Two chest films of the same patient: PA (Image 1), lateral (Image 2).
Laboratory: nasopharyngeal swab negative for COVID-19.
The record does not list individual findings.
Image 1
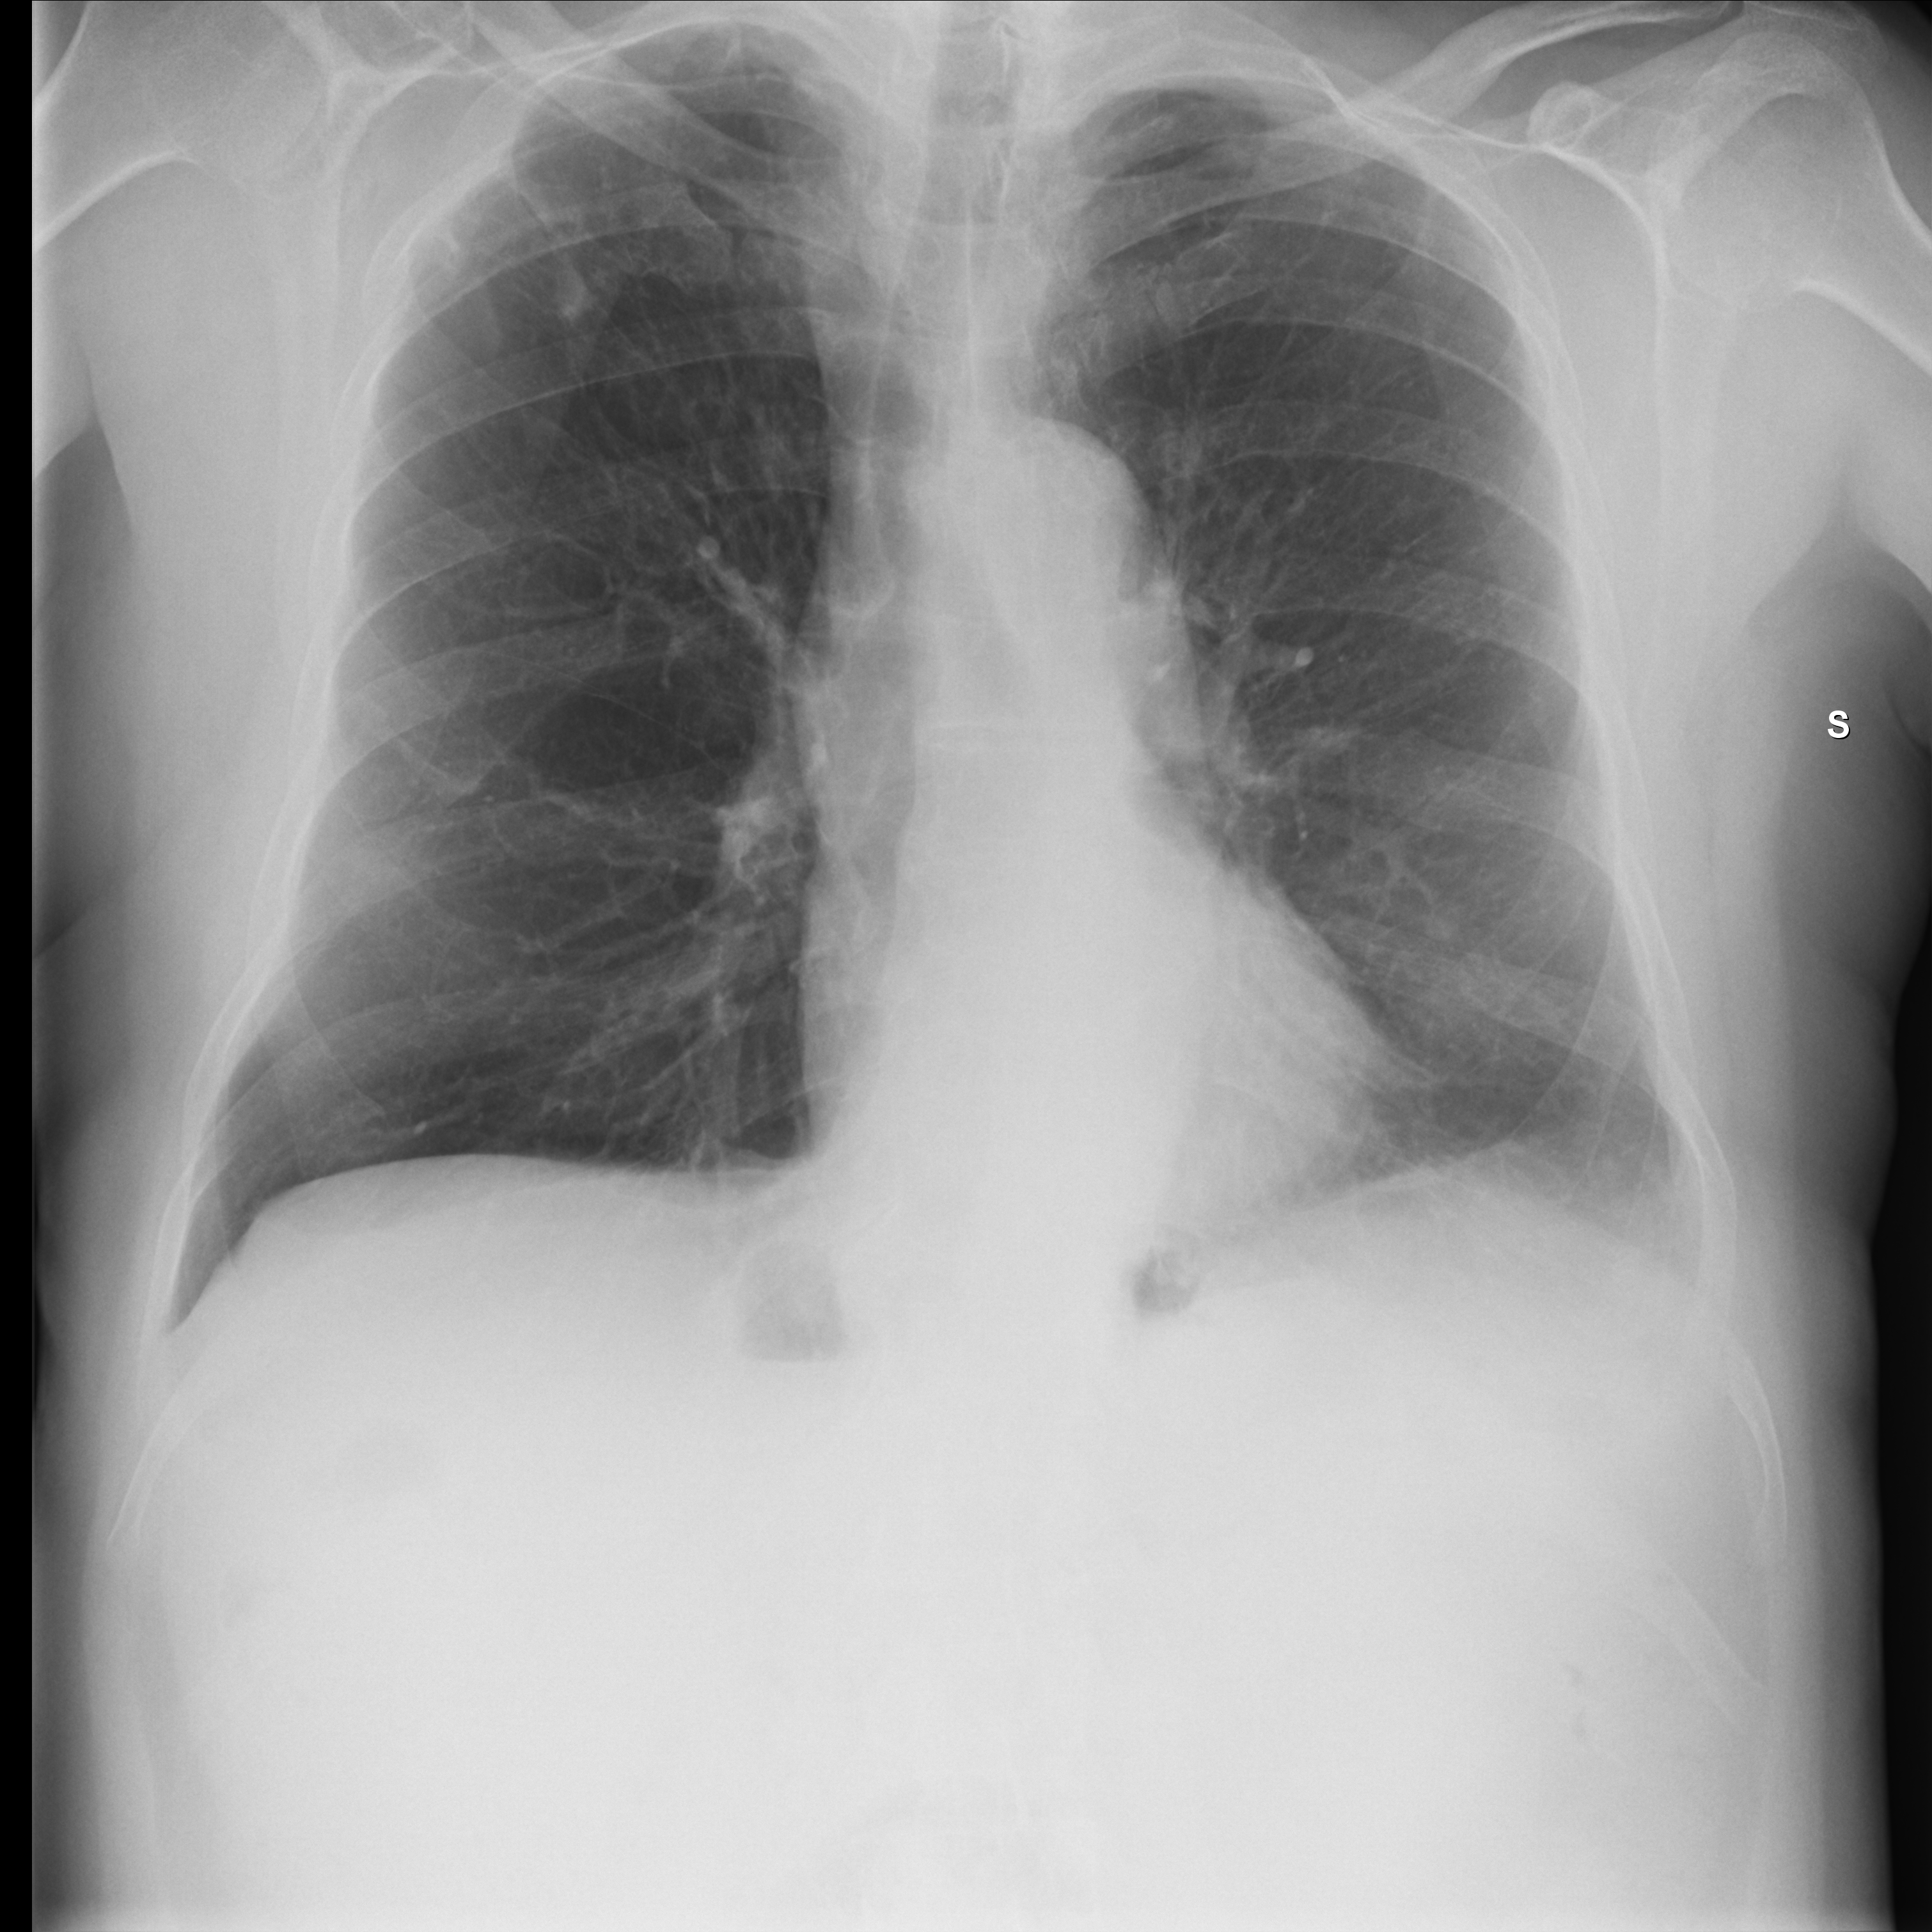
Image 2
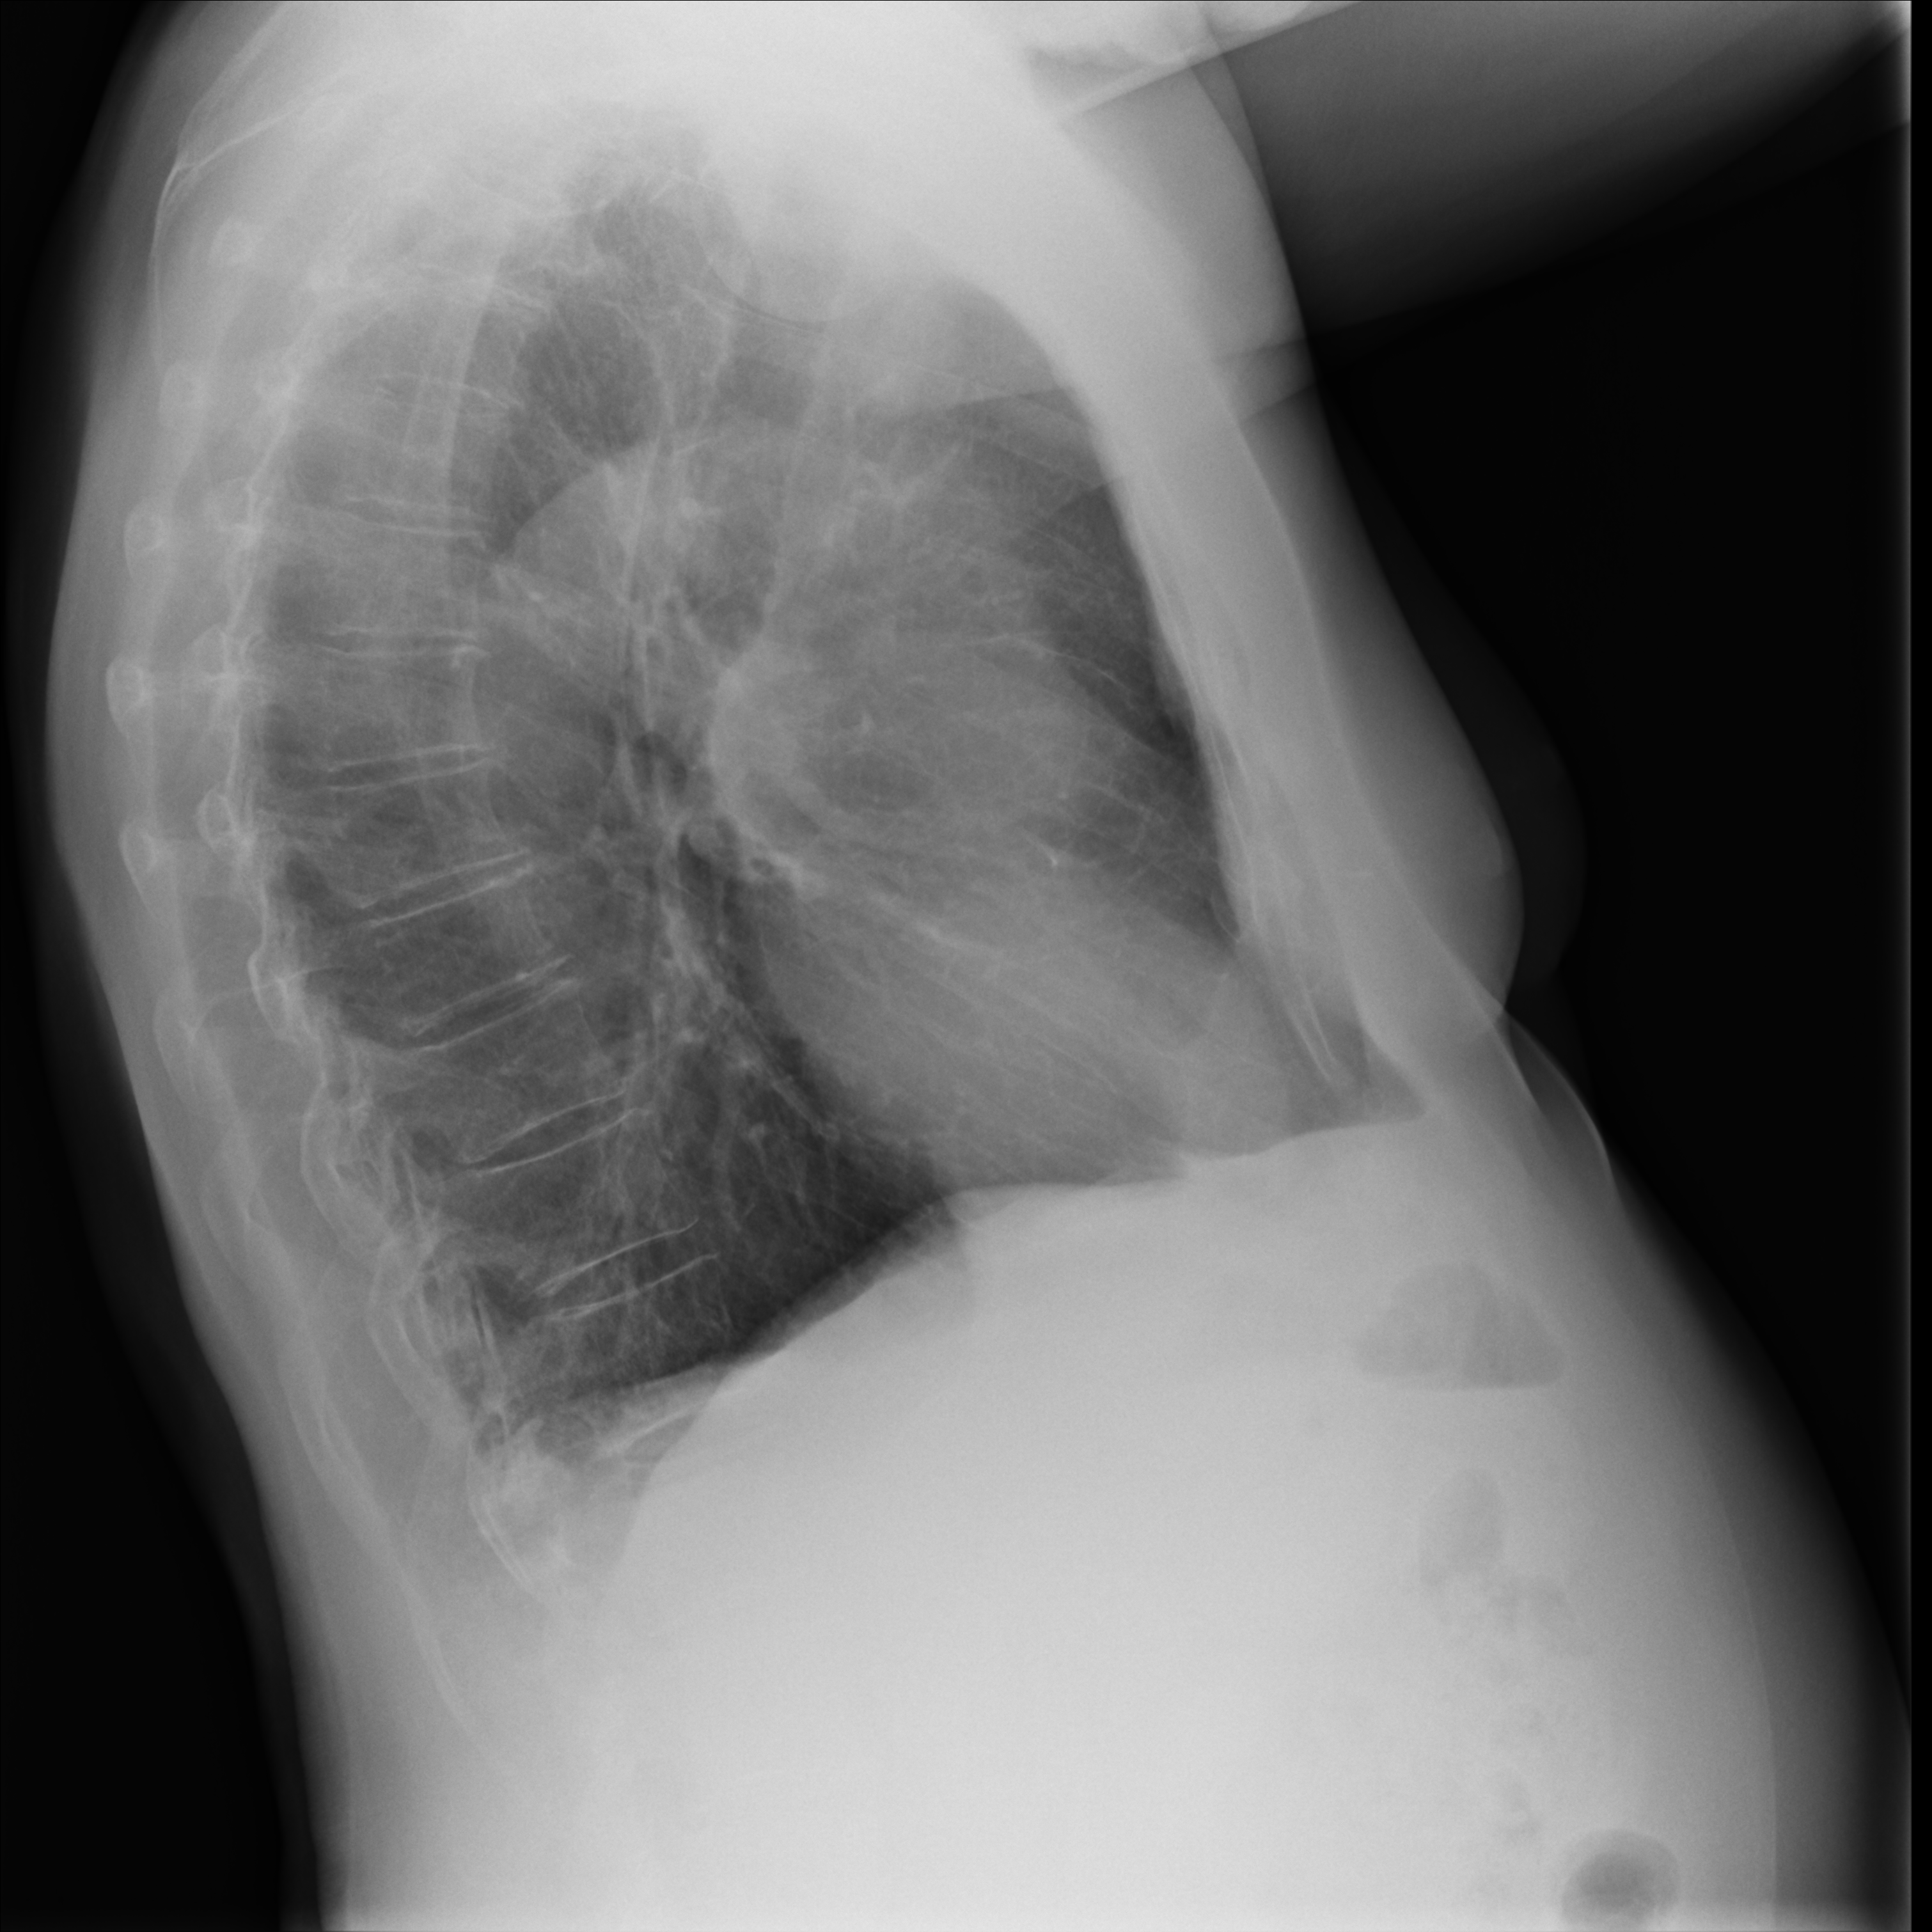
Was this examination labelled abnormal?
Yes. The examination was classed as showing a radiological finding.